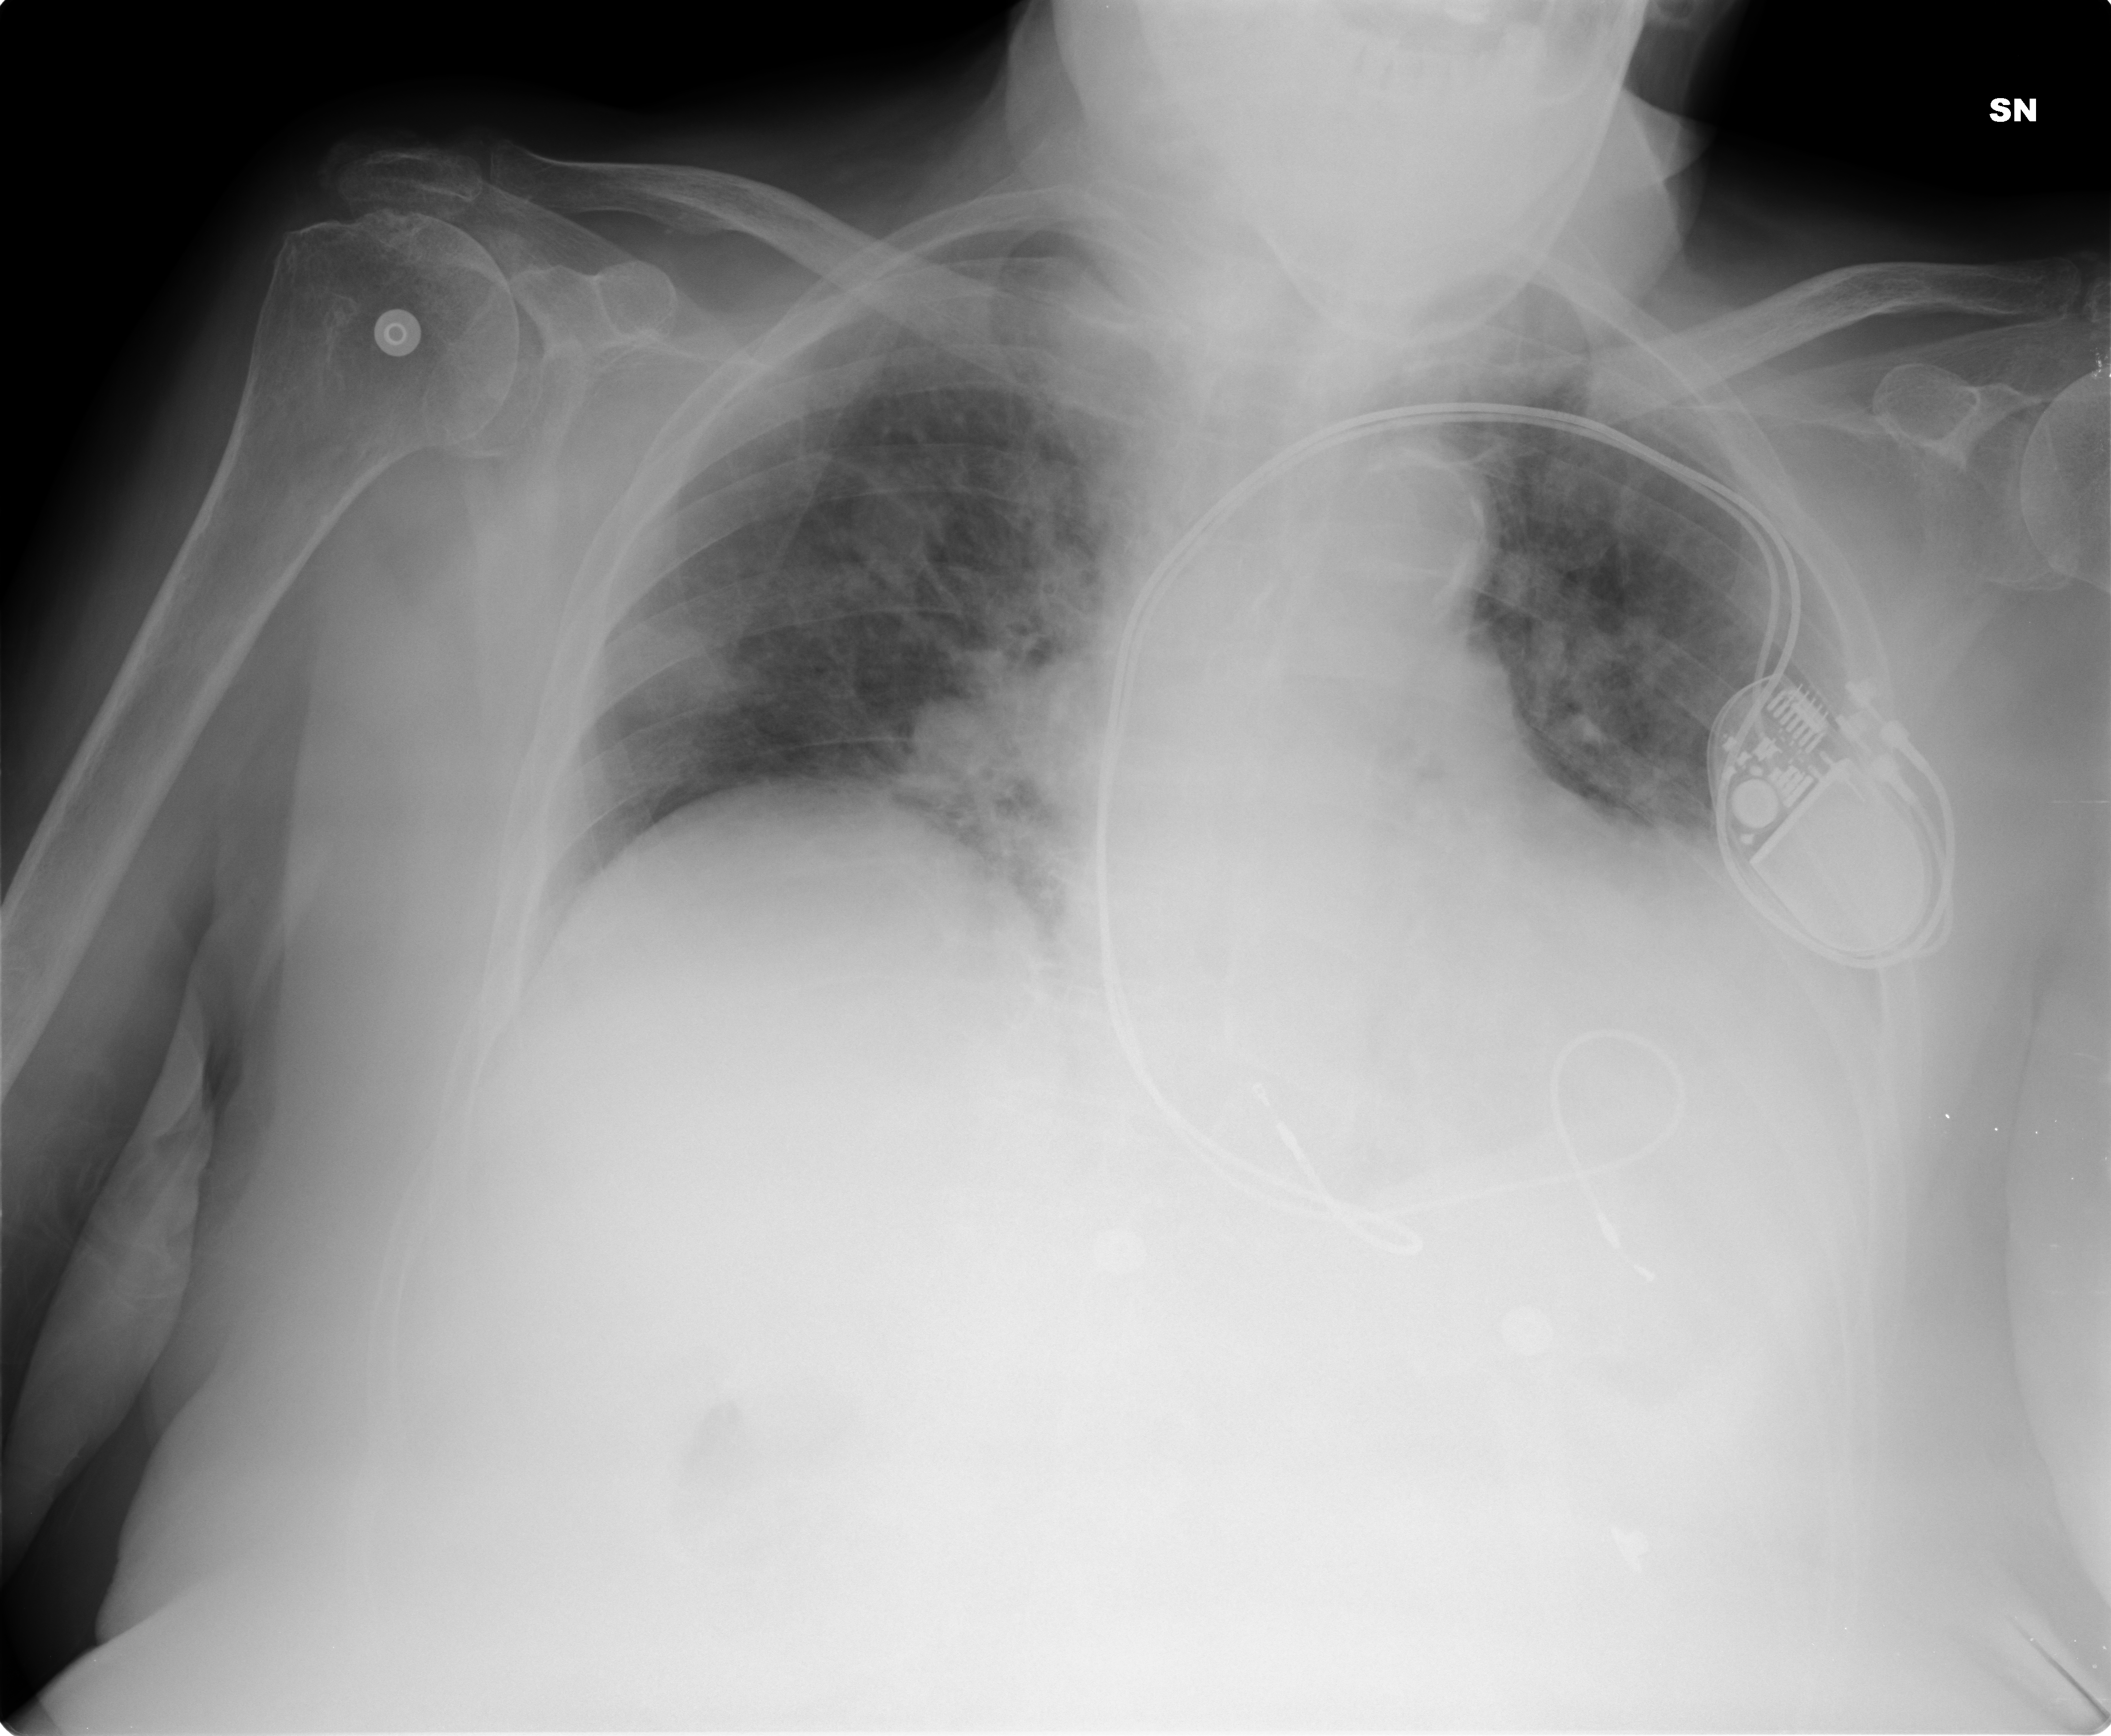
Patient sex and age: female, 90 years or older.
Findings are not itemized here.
Radiograph of the thorax.
SARS-CoV-2 swab:
Negative.